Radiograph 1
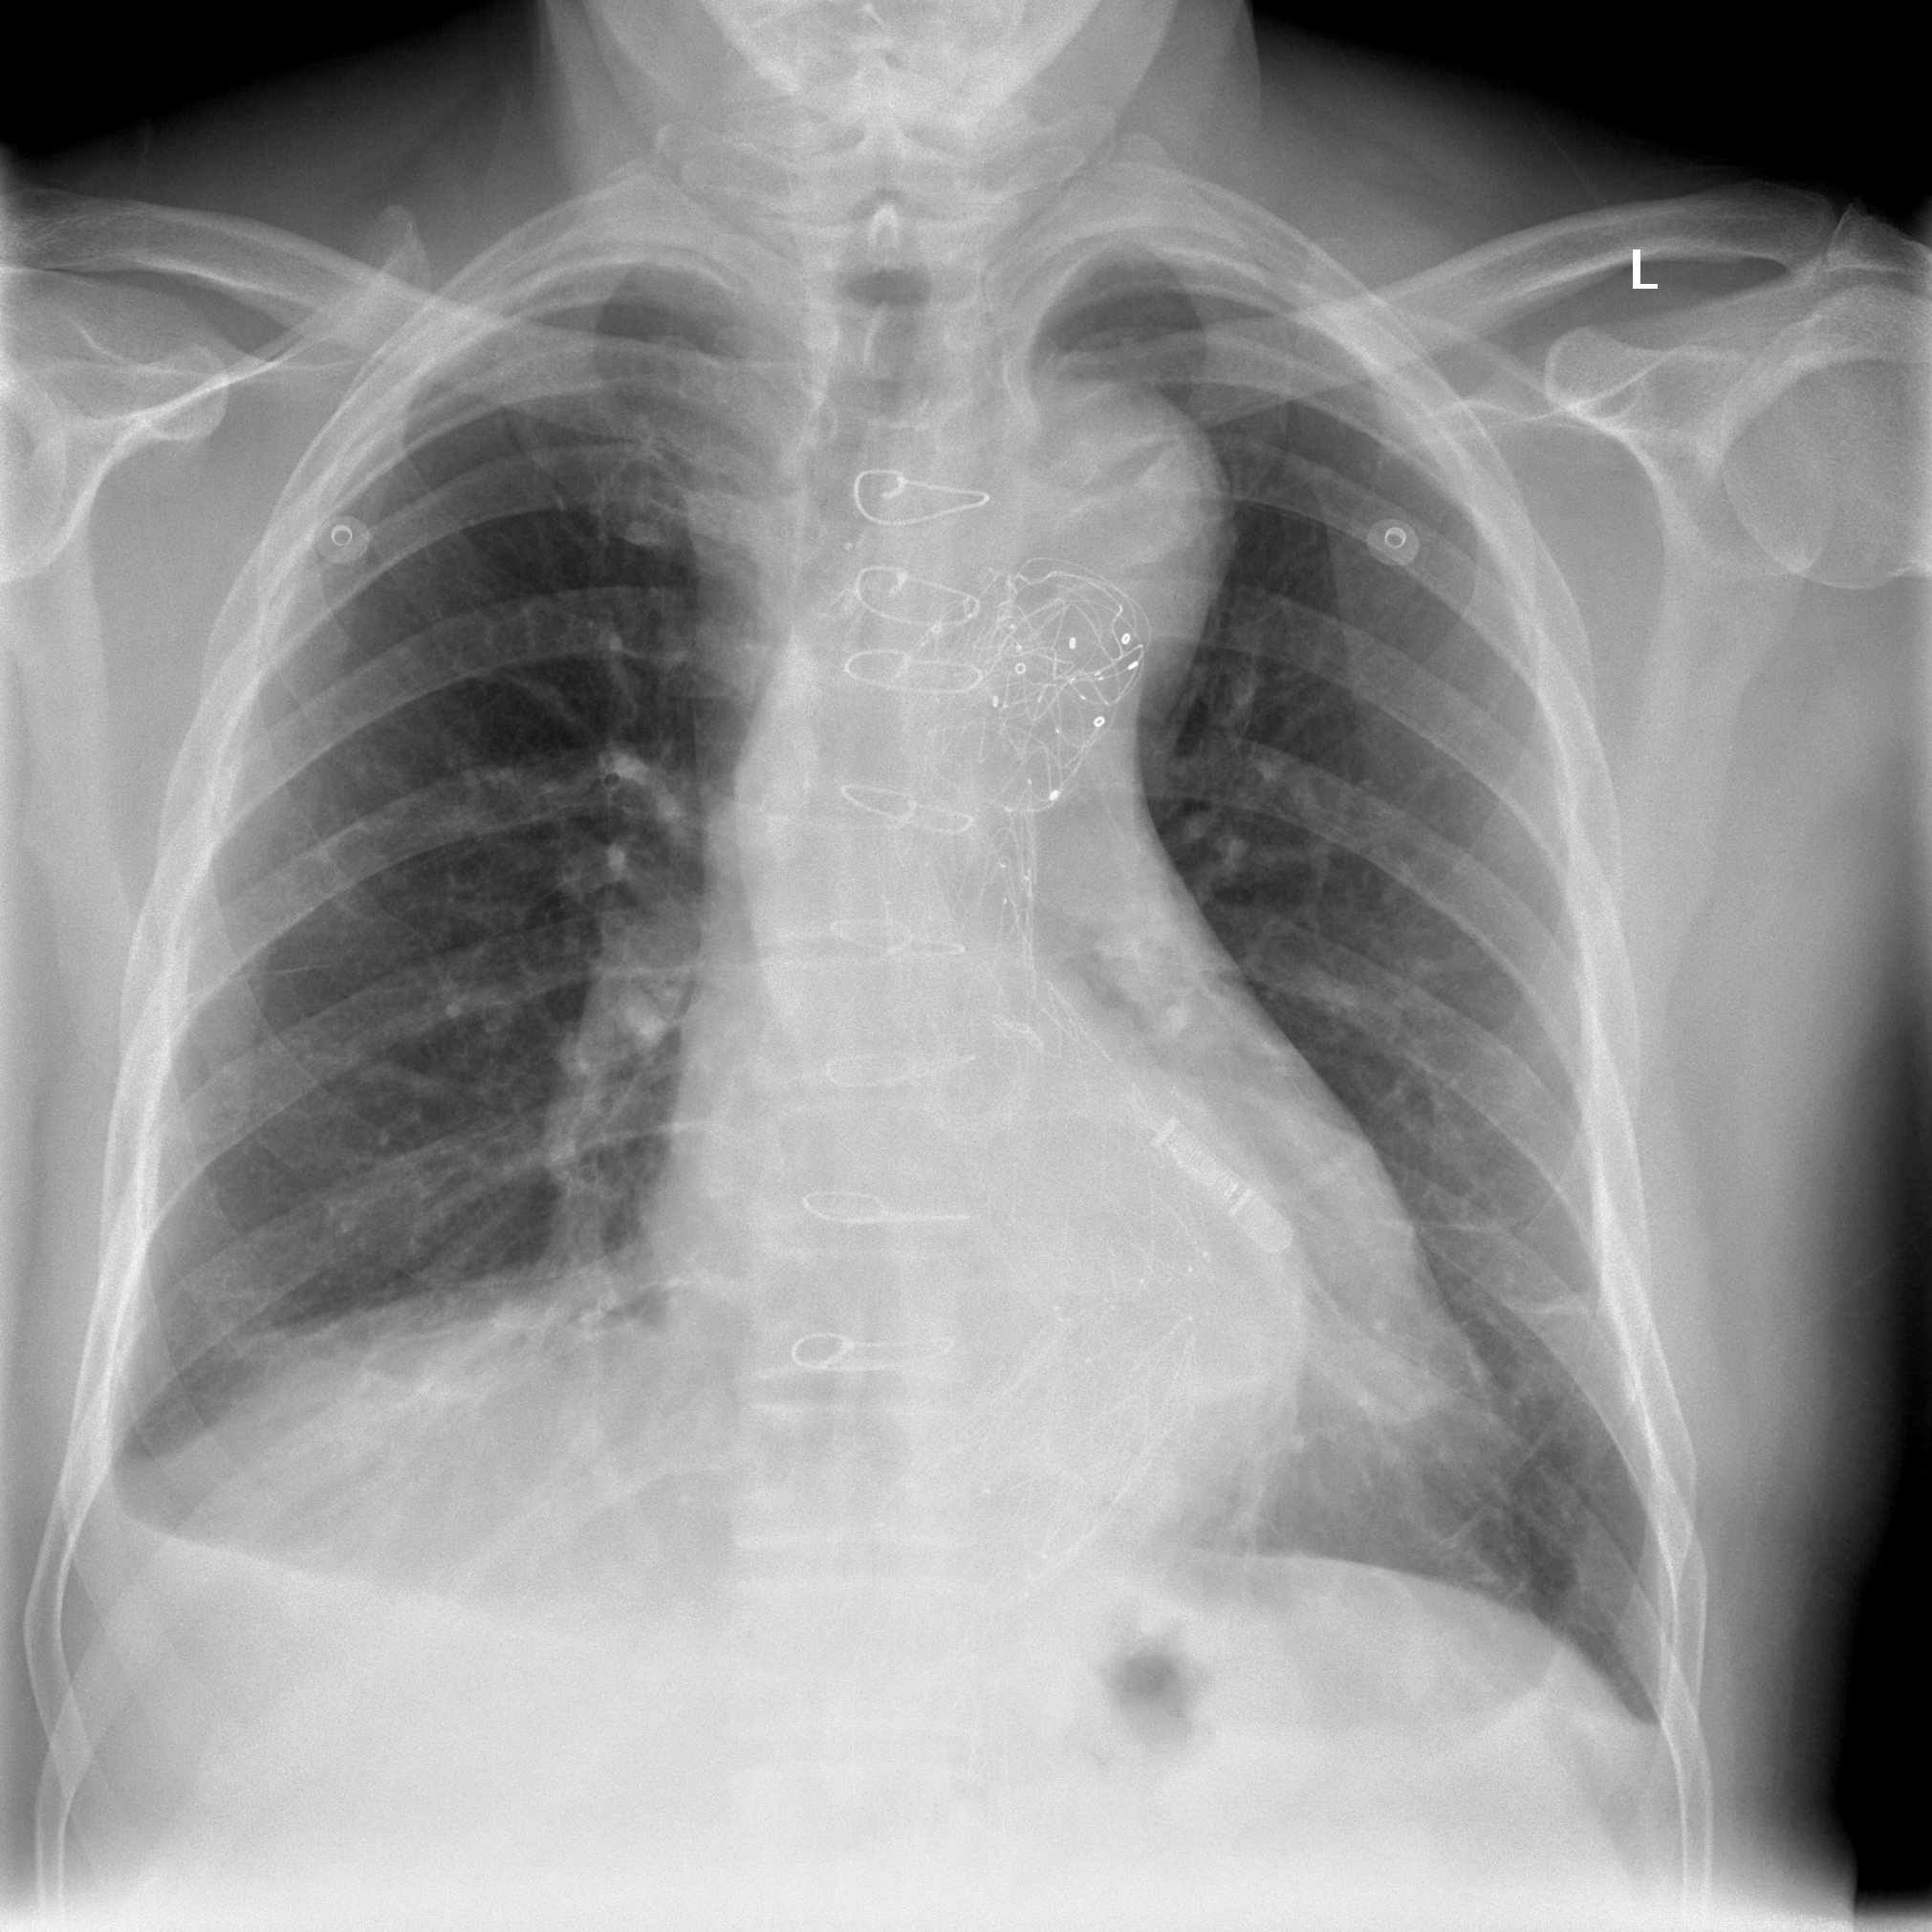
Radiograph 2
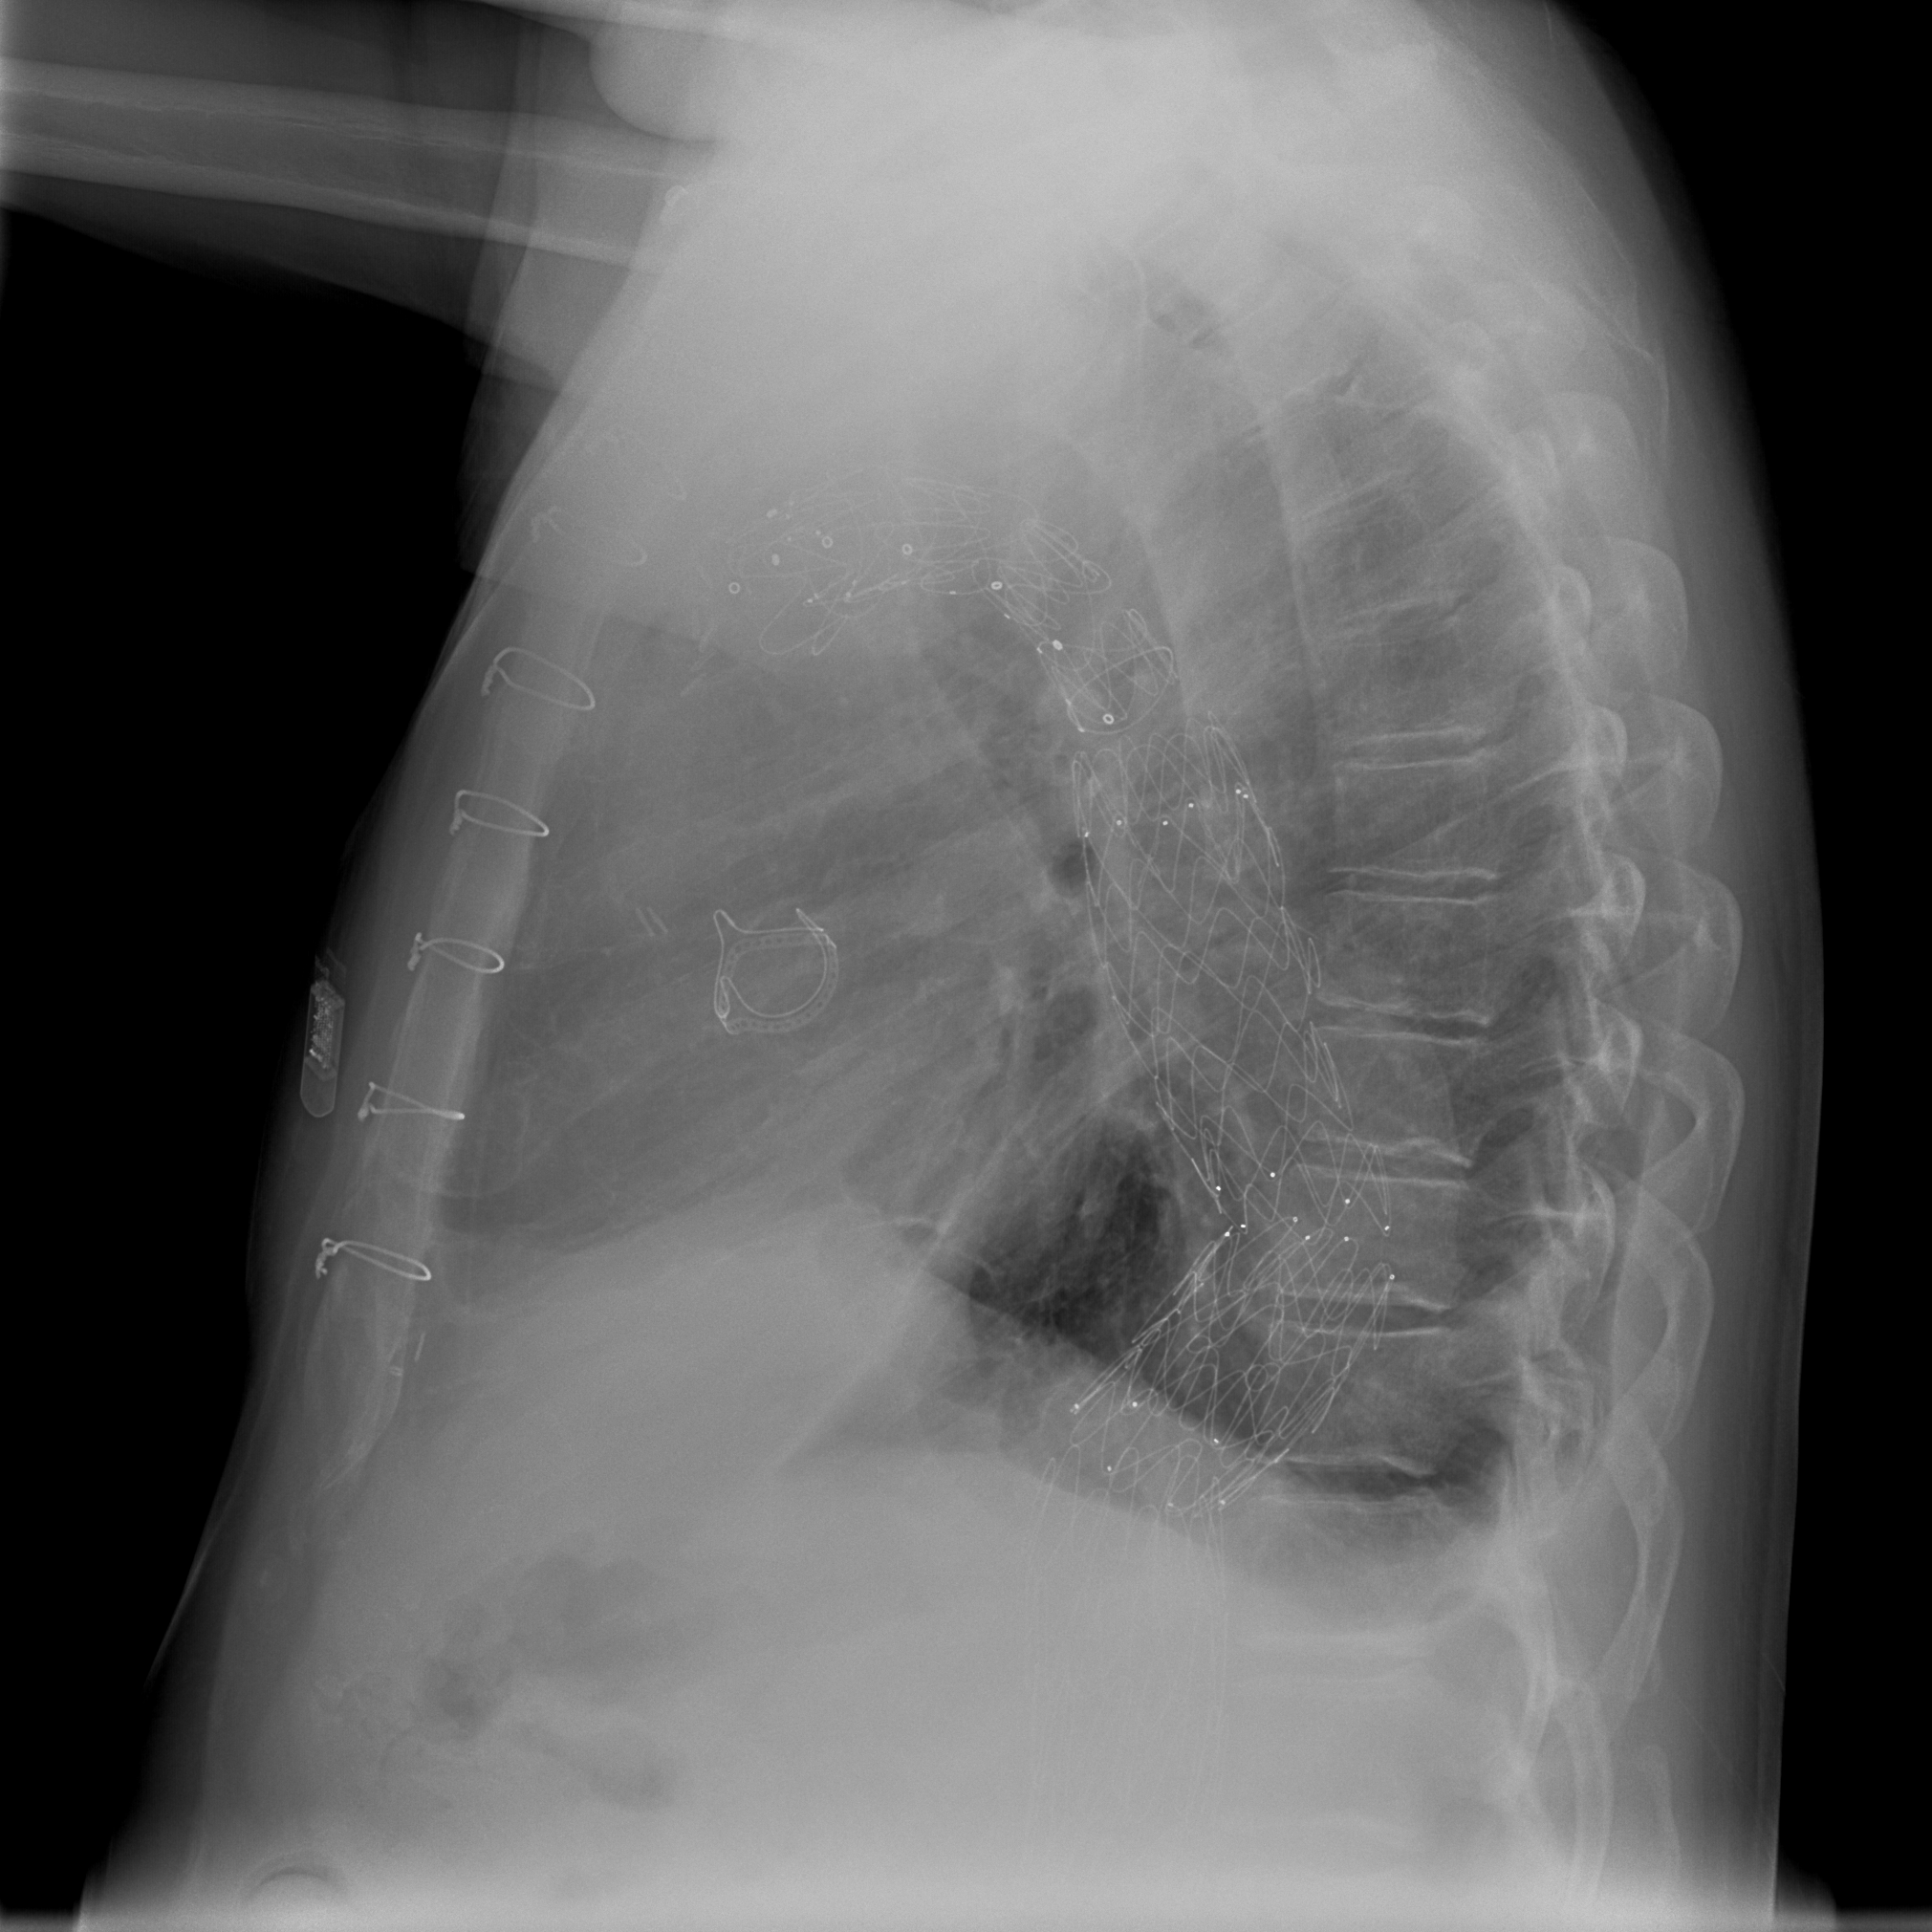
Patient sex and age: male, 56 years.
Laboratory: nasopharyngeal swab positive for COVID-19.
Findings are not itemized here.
Examination: chest radiography. Views: PA (Radiograph 1), lateral (Radiograph 2).
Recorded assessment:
No apparent lung pathology.